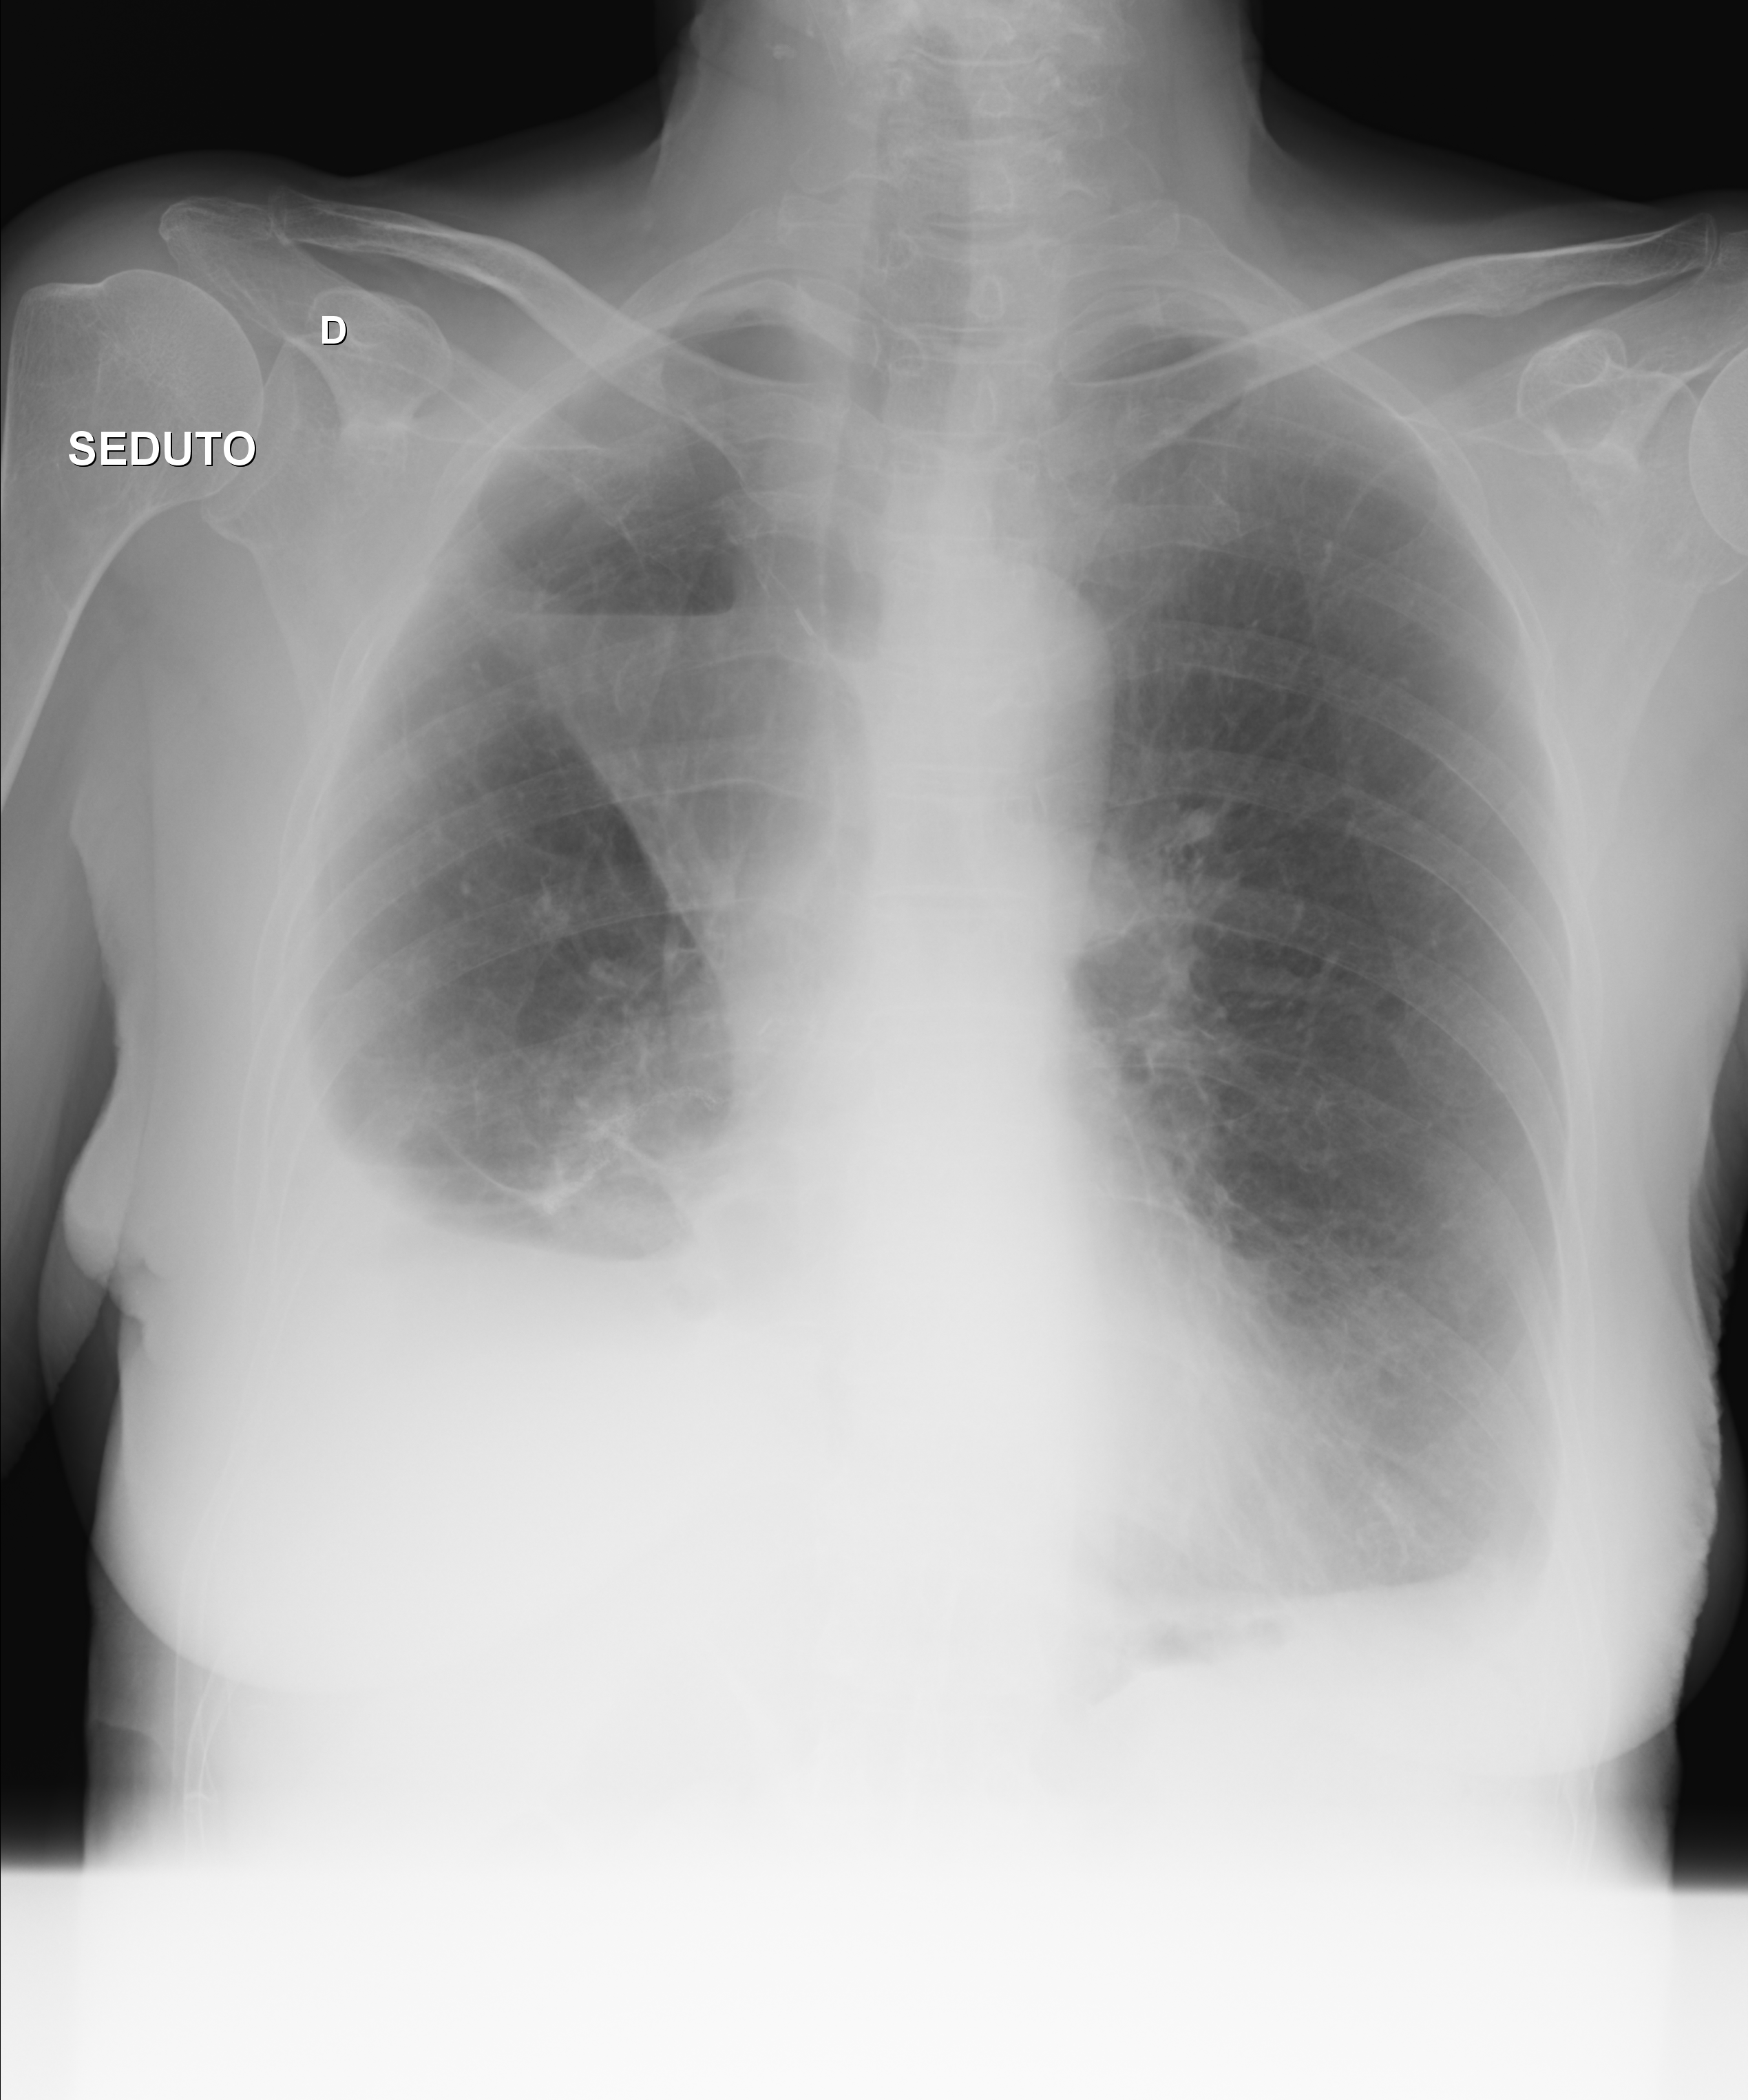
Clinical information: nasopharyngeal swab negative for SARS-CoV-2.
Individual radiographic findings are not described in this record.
Examination: chest X-ray
Projection: AP (anteroposterior)
Recorded assessment: radiological finding recorded